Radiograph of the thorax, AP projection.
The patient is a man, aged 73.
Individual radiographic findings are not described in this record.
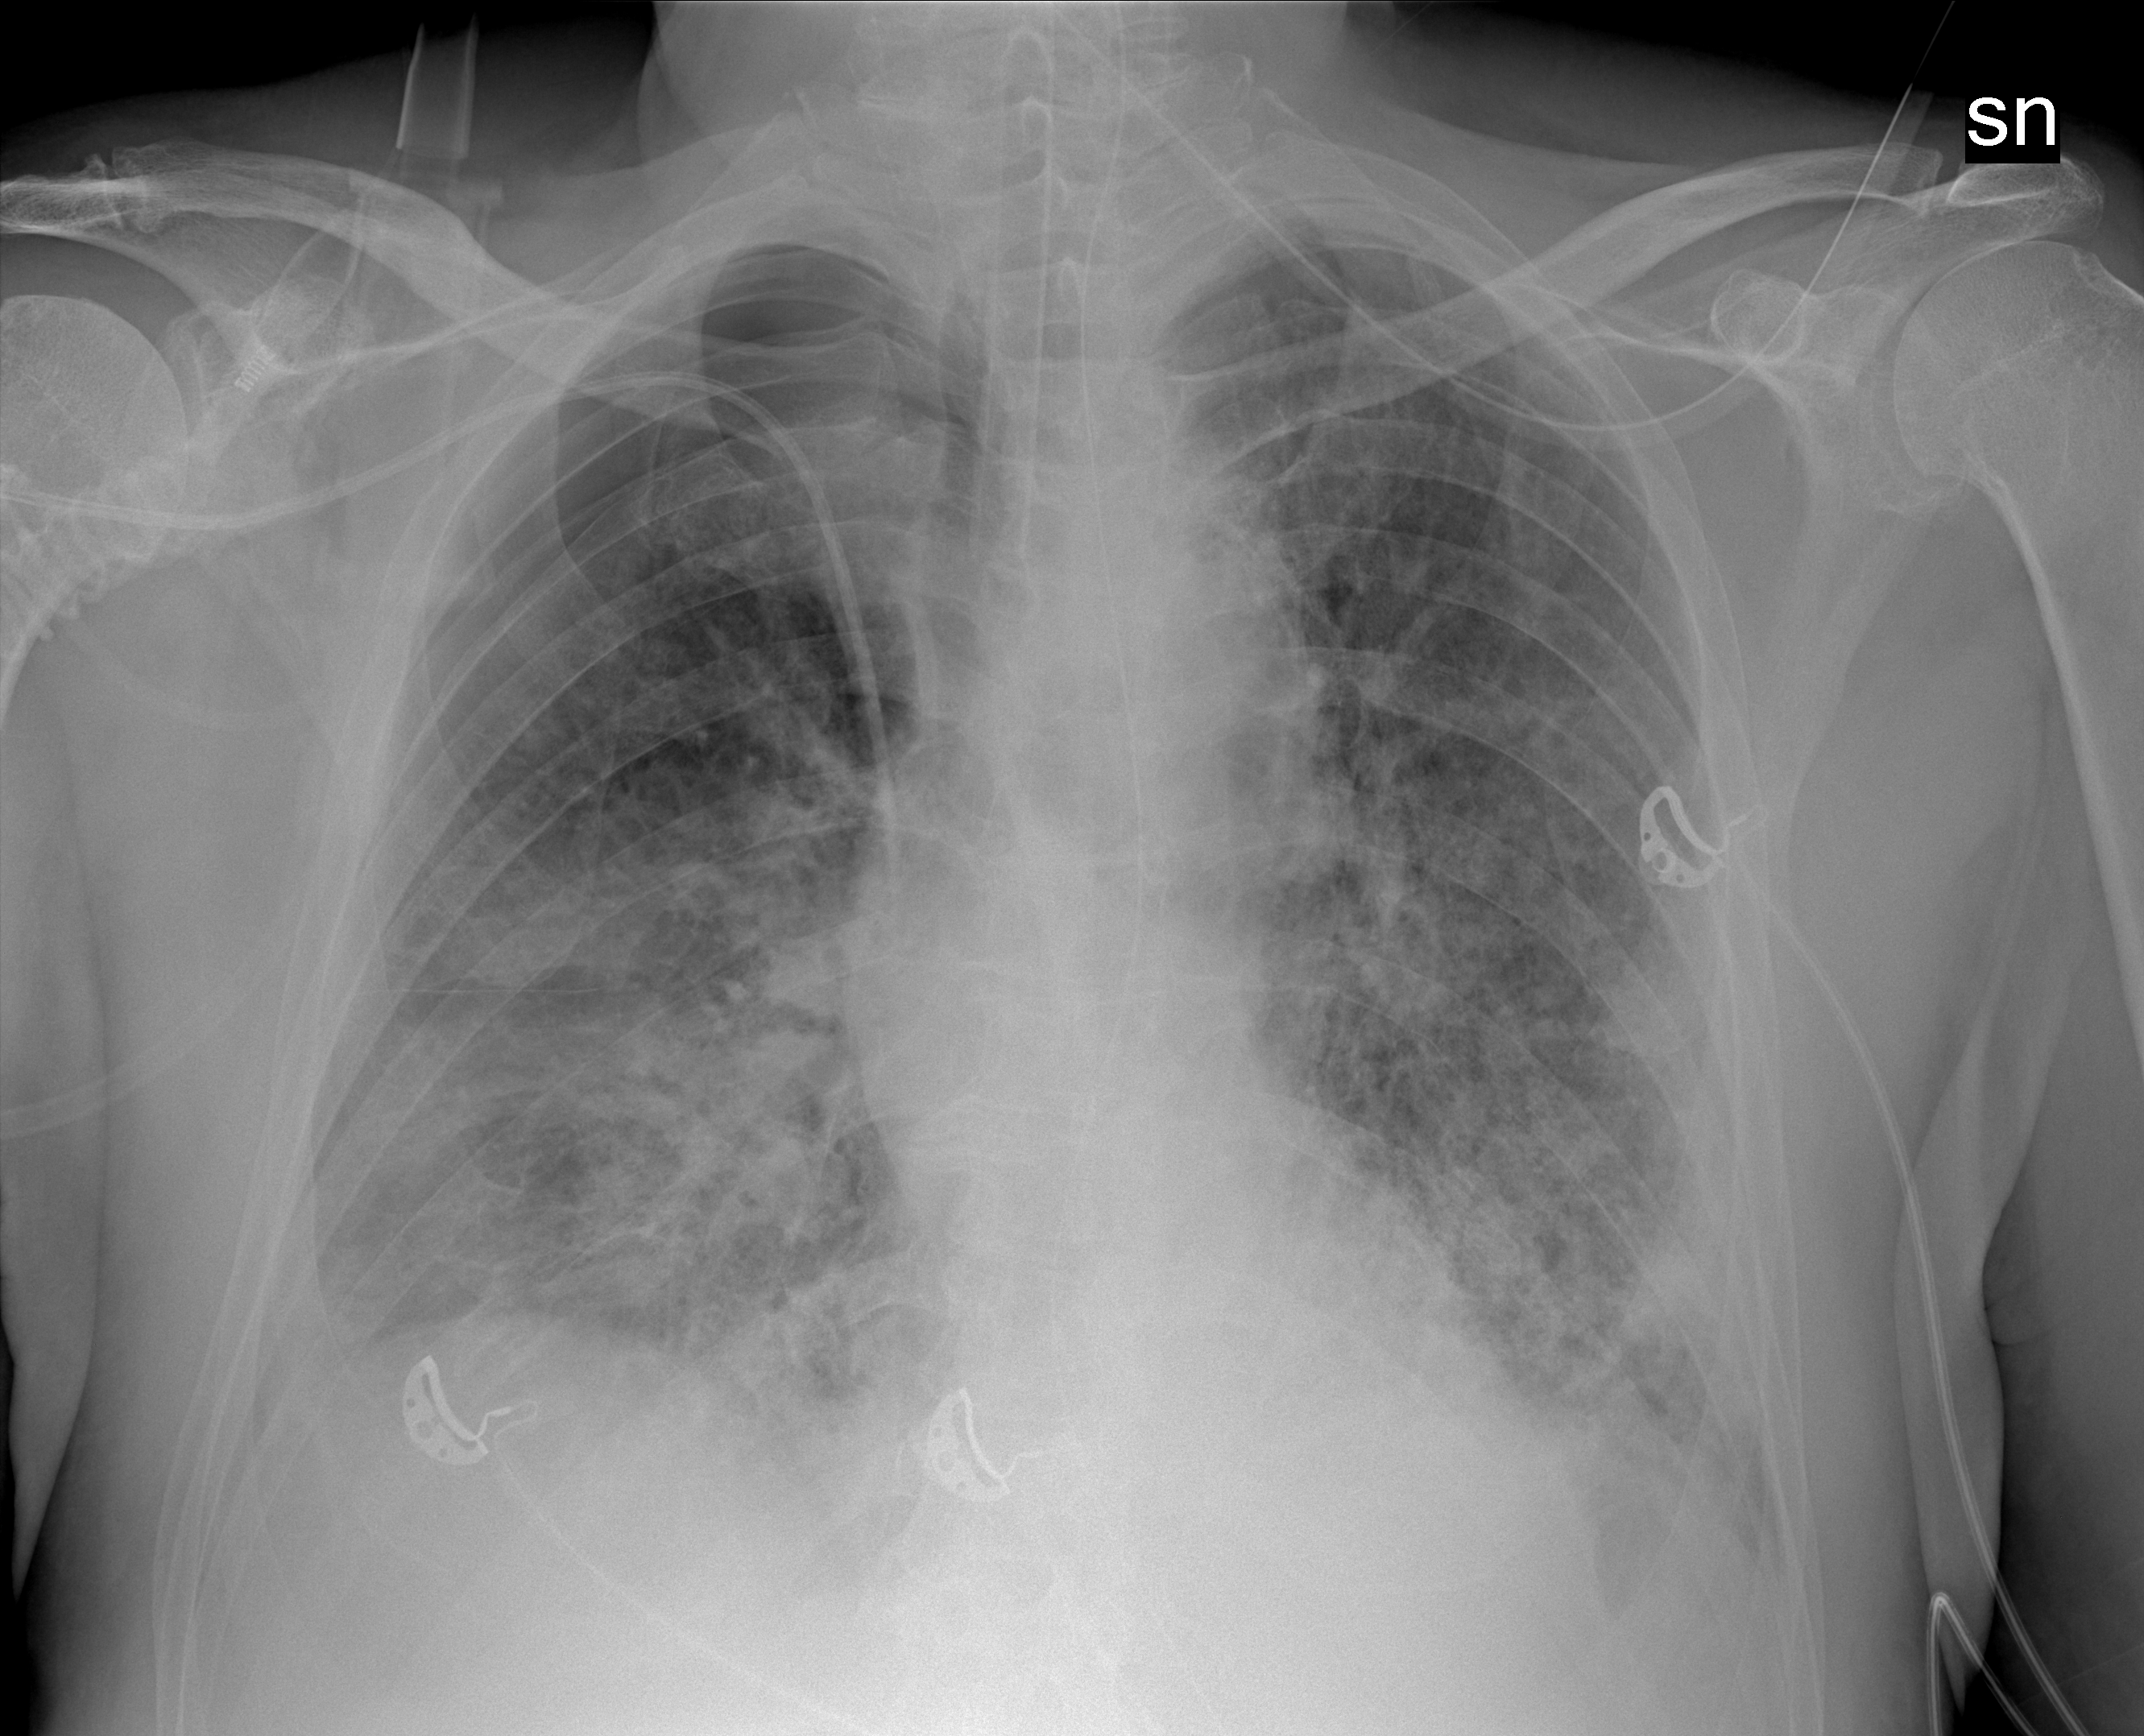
Laboratory testing of a nasopharyngeal swab was positive for SARS-CoV-2.
Radiologists classed the examination as showing a radiological finding.